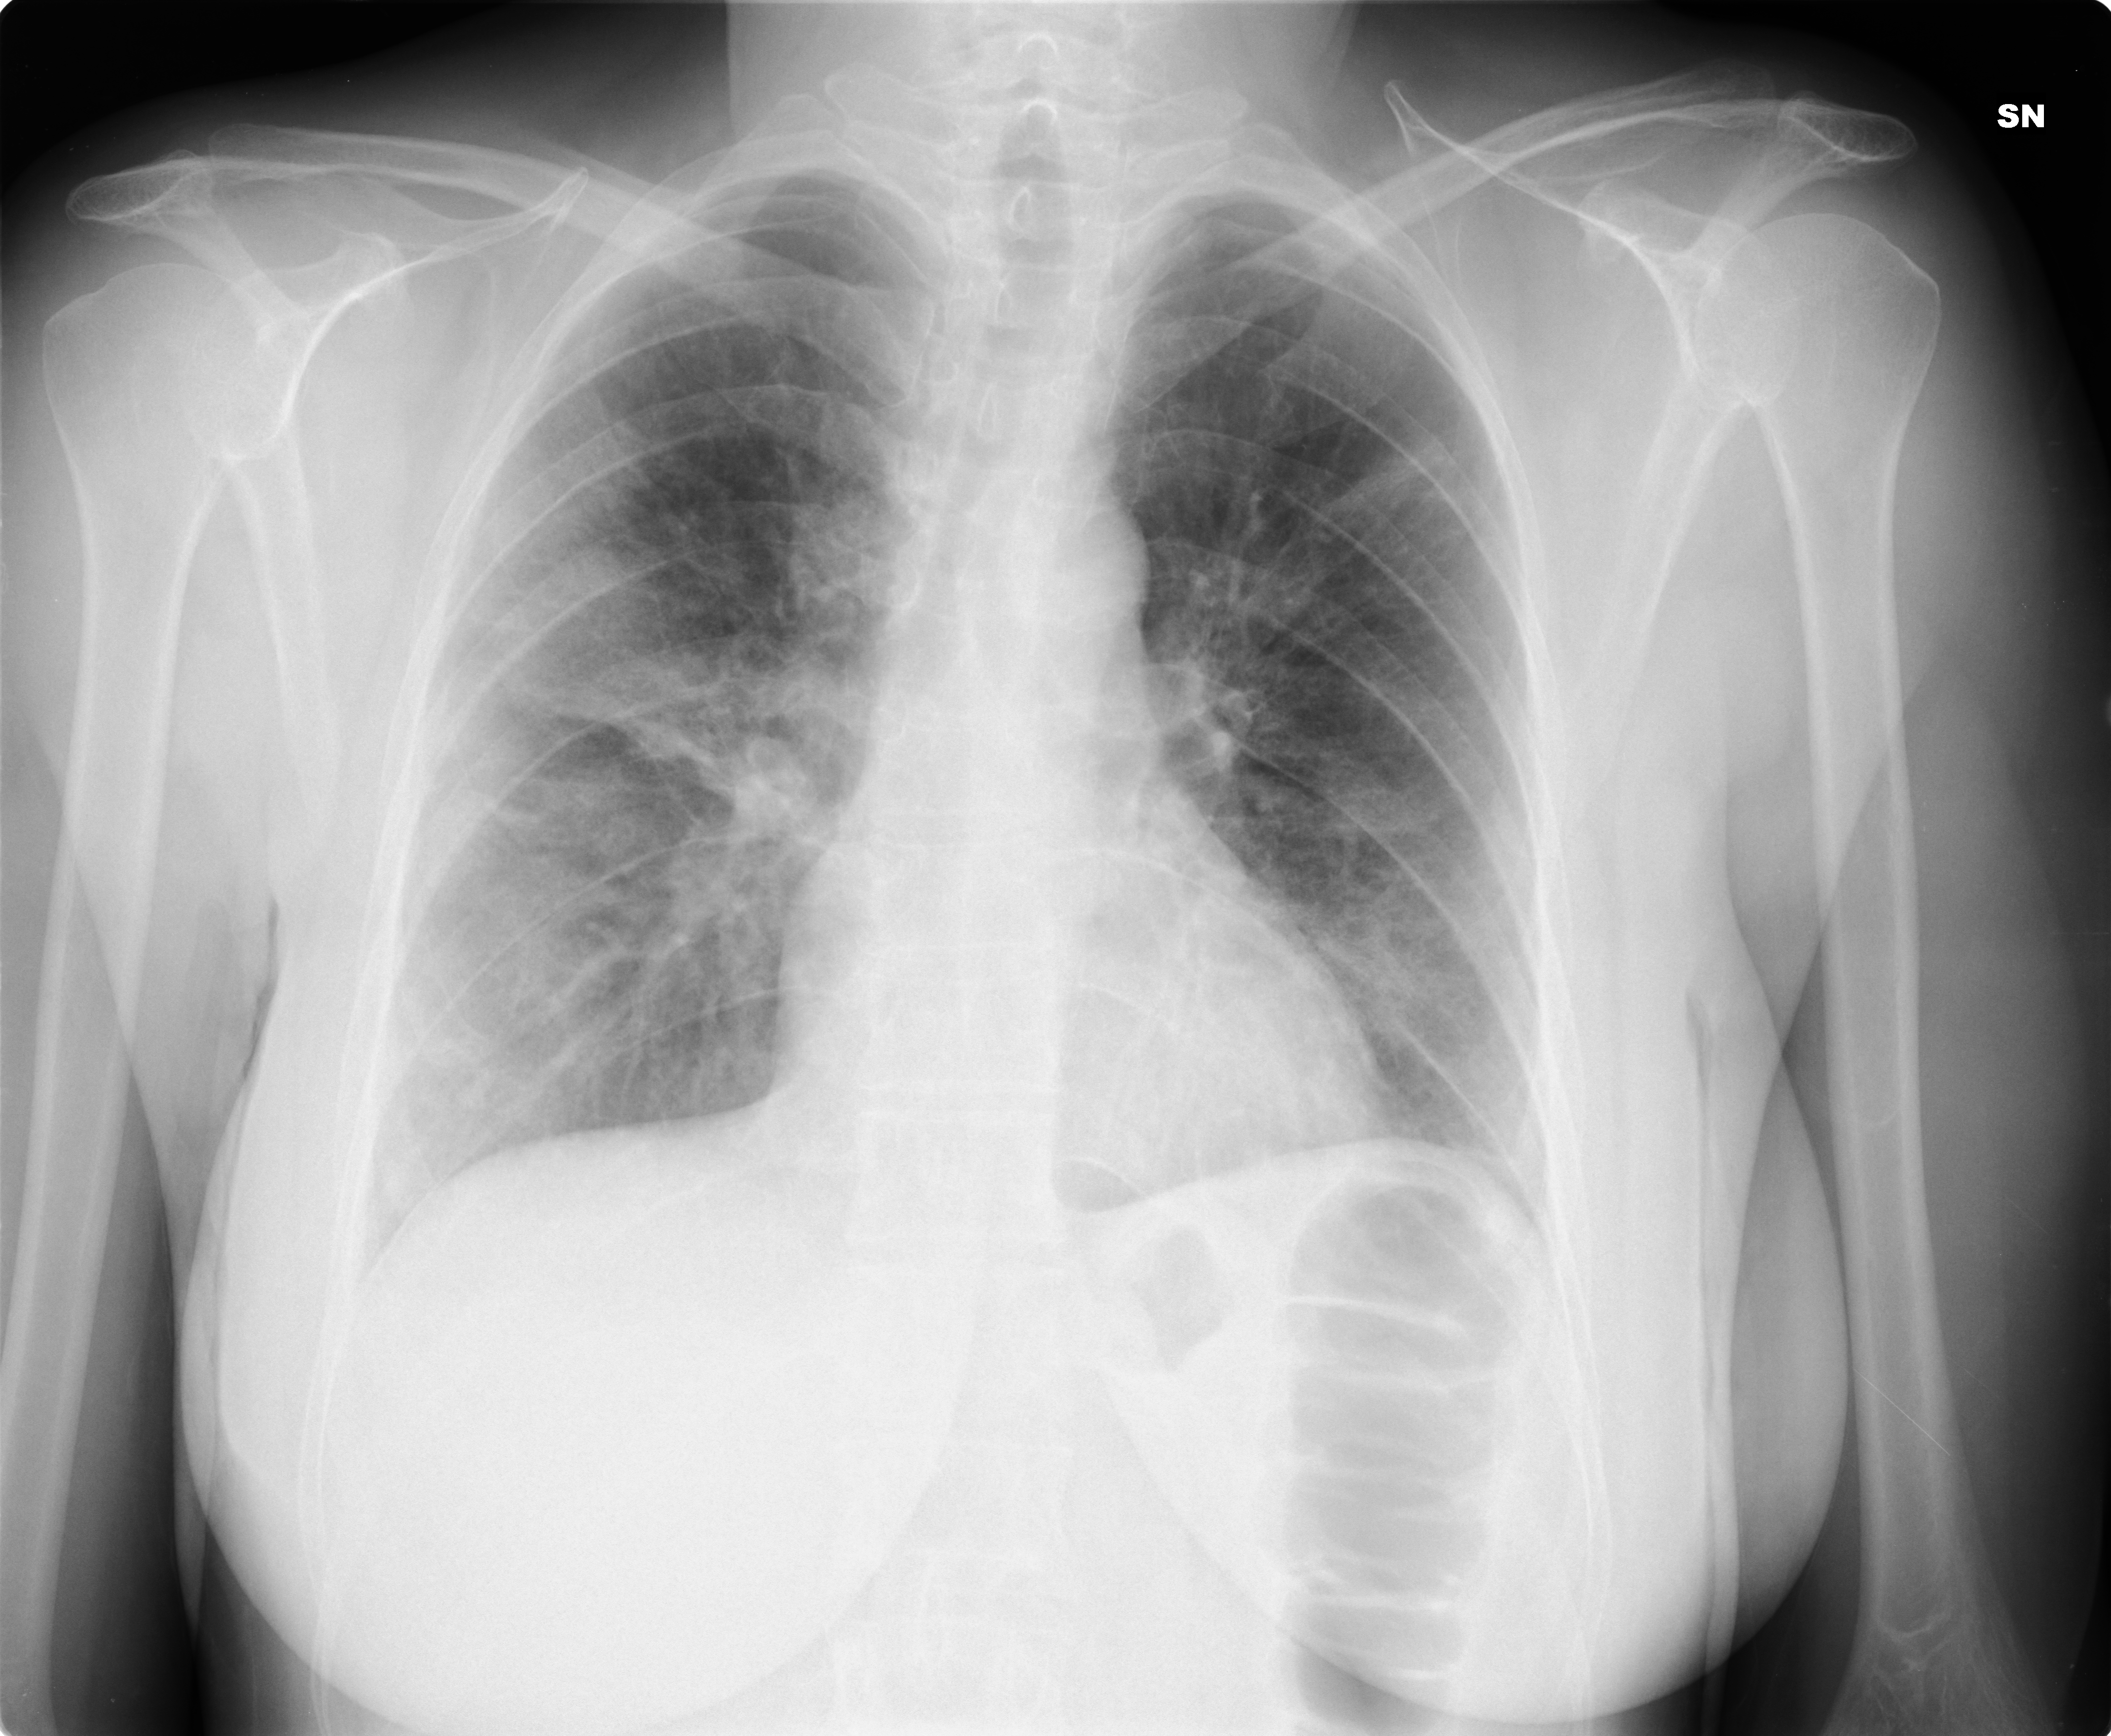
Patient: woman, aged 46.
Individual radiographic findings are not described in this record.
Chest X-ray (CXR).
Radiologists recorded an abnormal finding.
The patient's COVID-19 swab test came back positive.